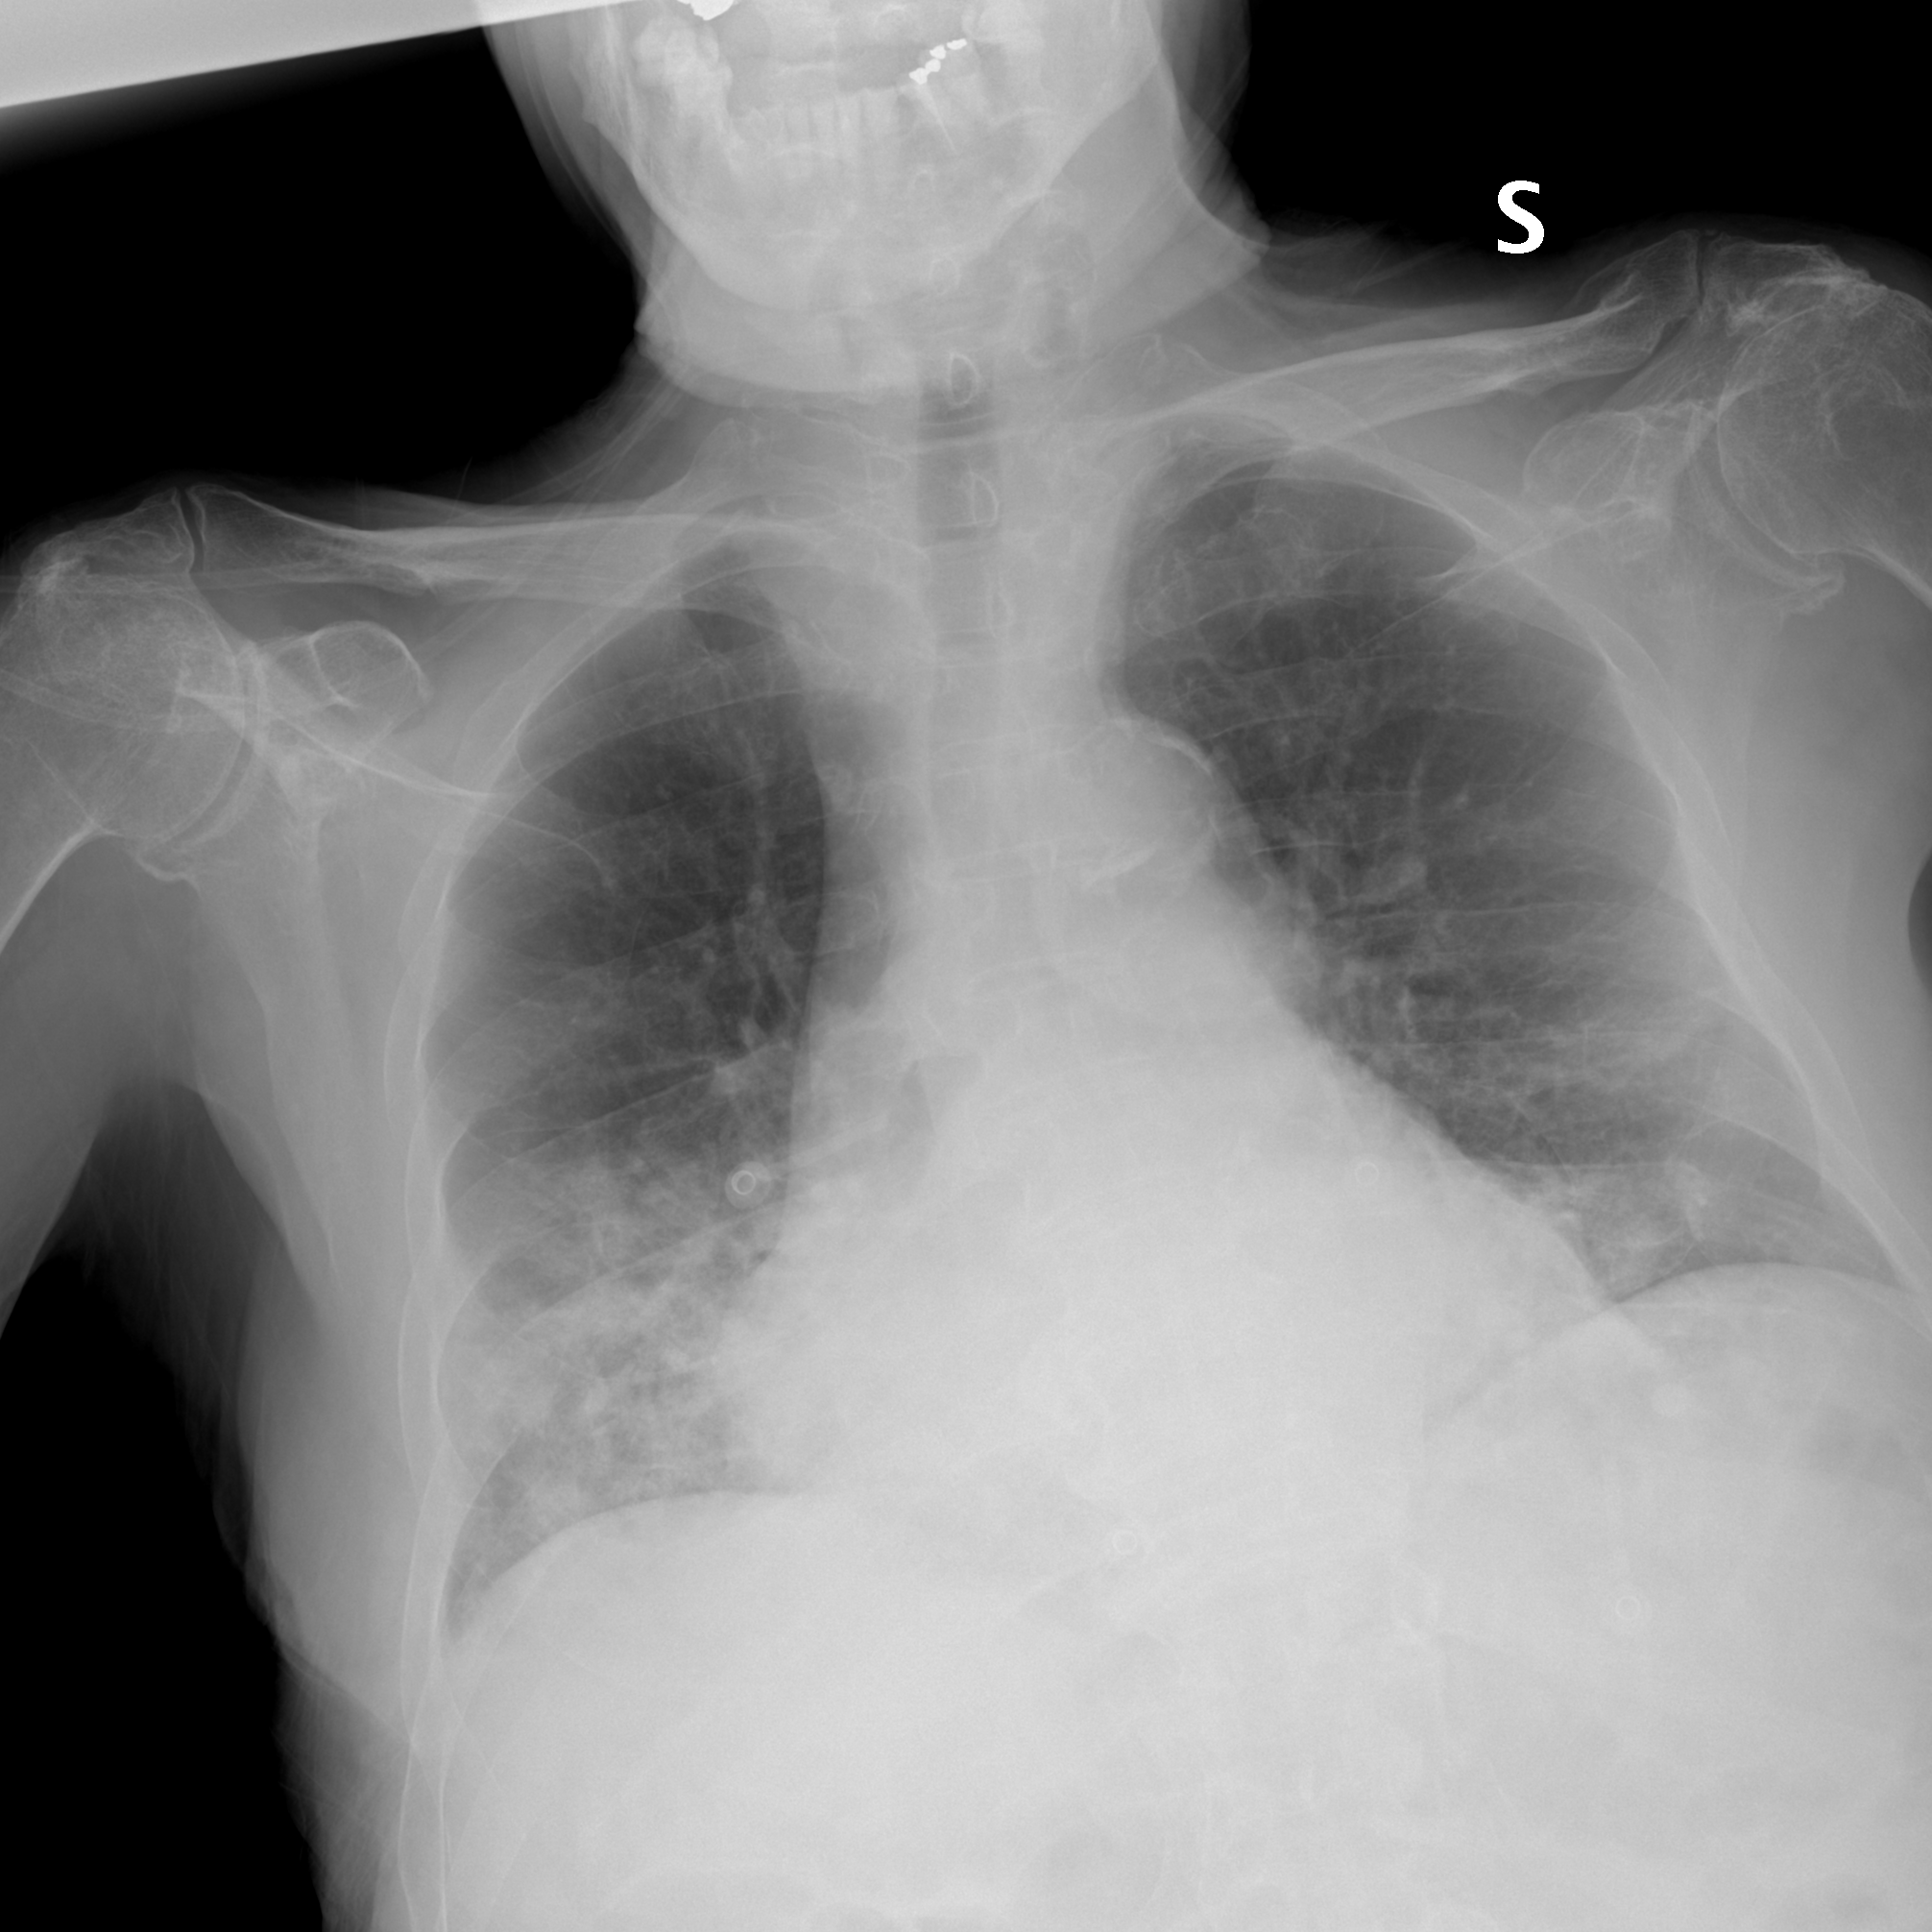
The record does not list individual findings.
CXR, AP (anteroposterior).
The nasopharyngeal swab was positive for SARS-CoV-2.